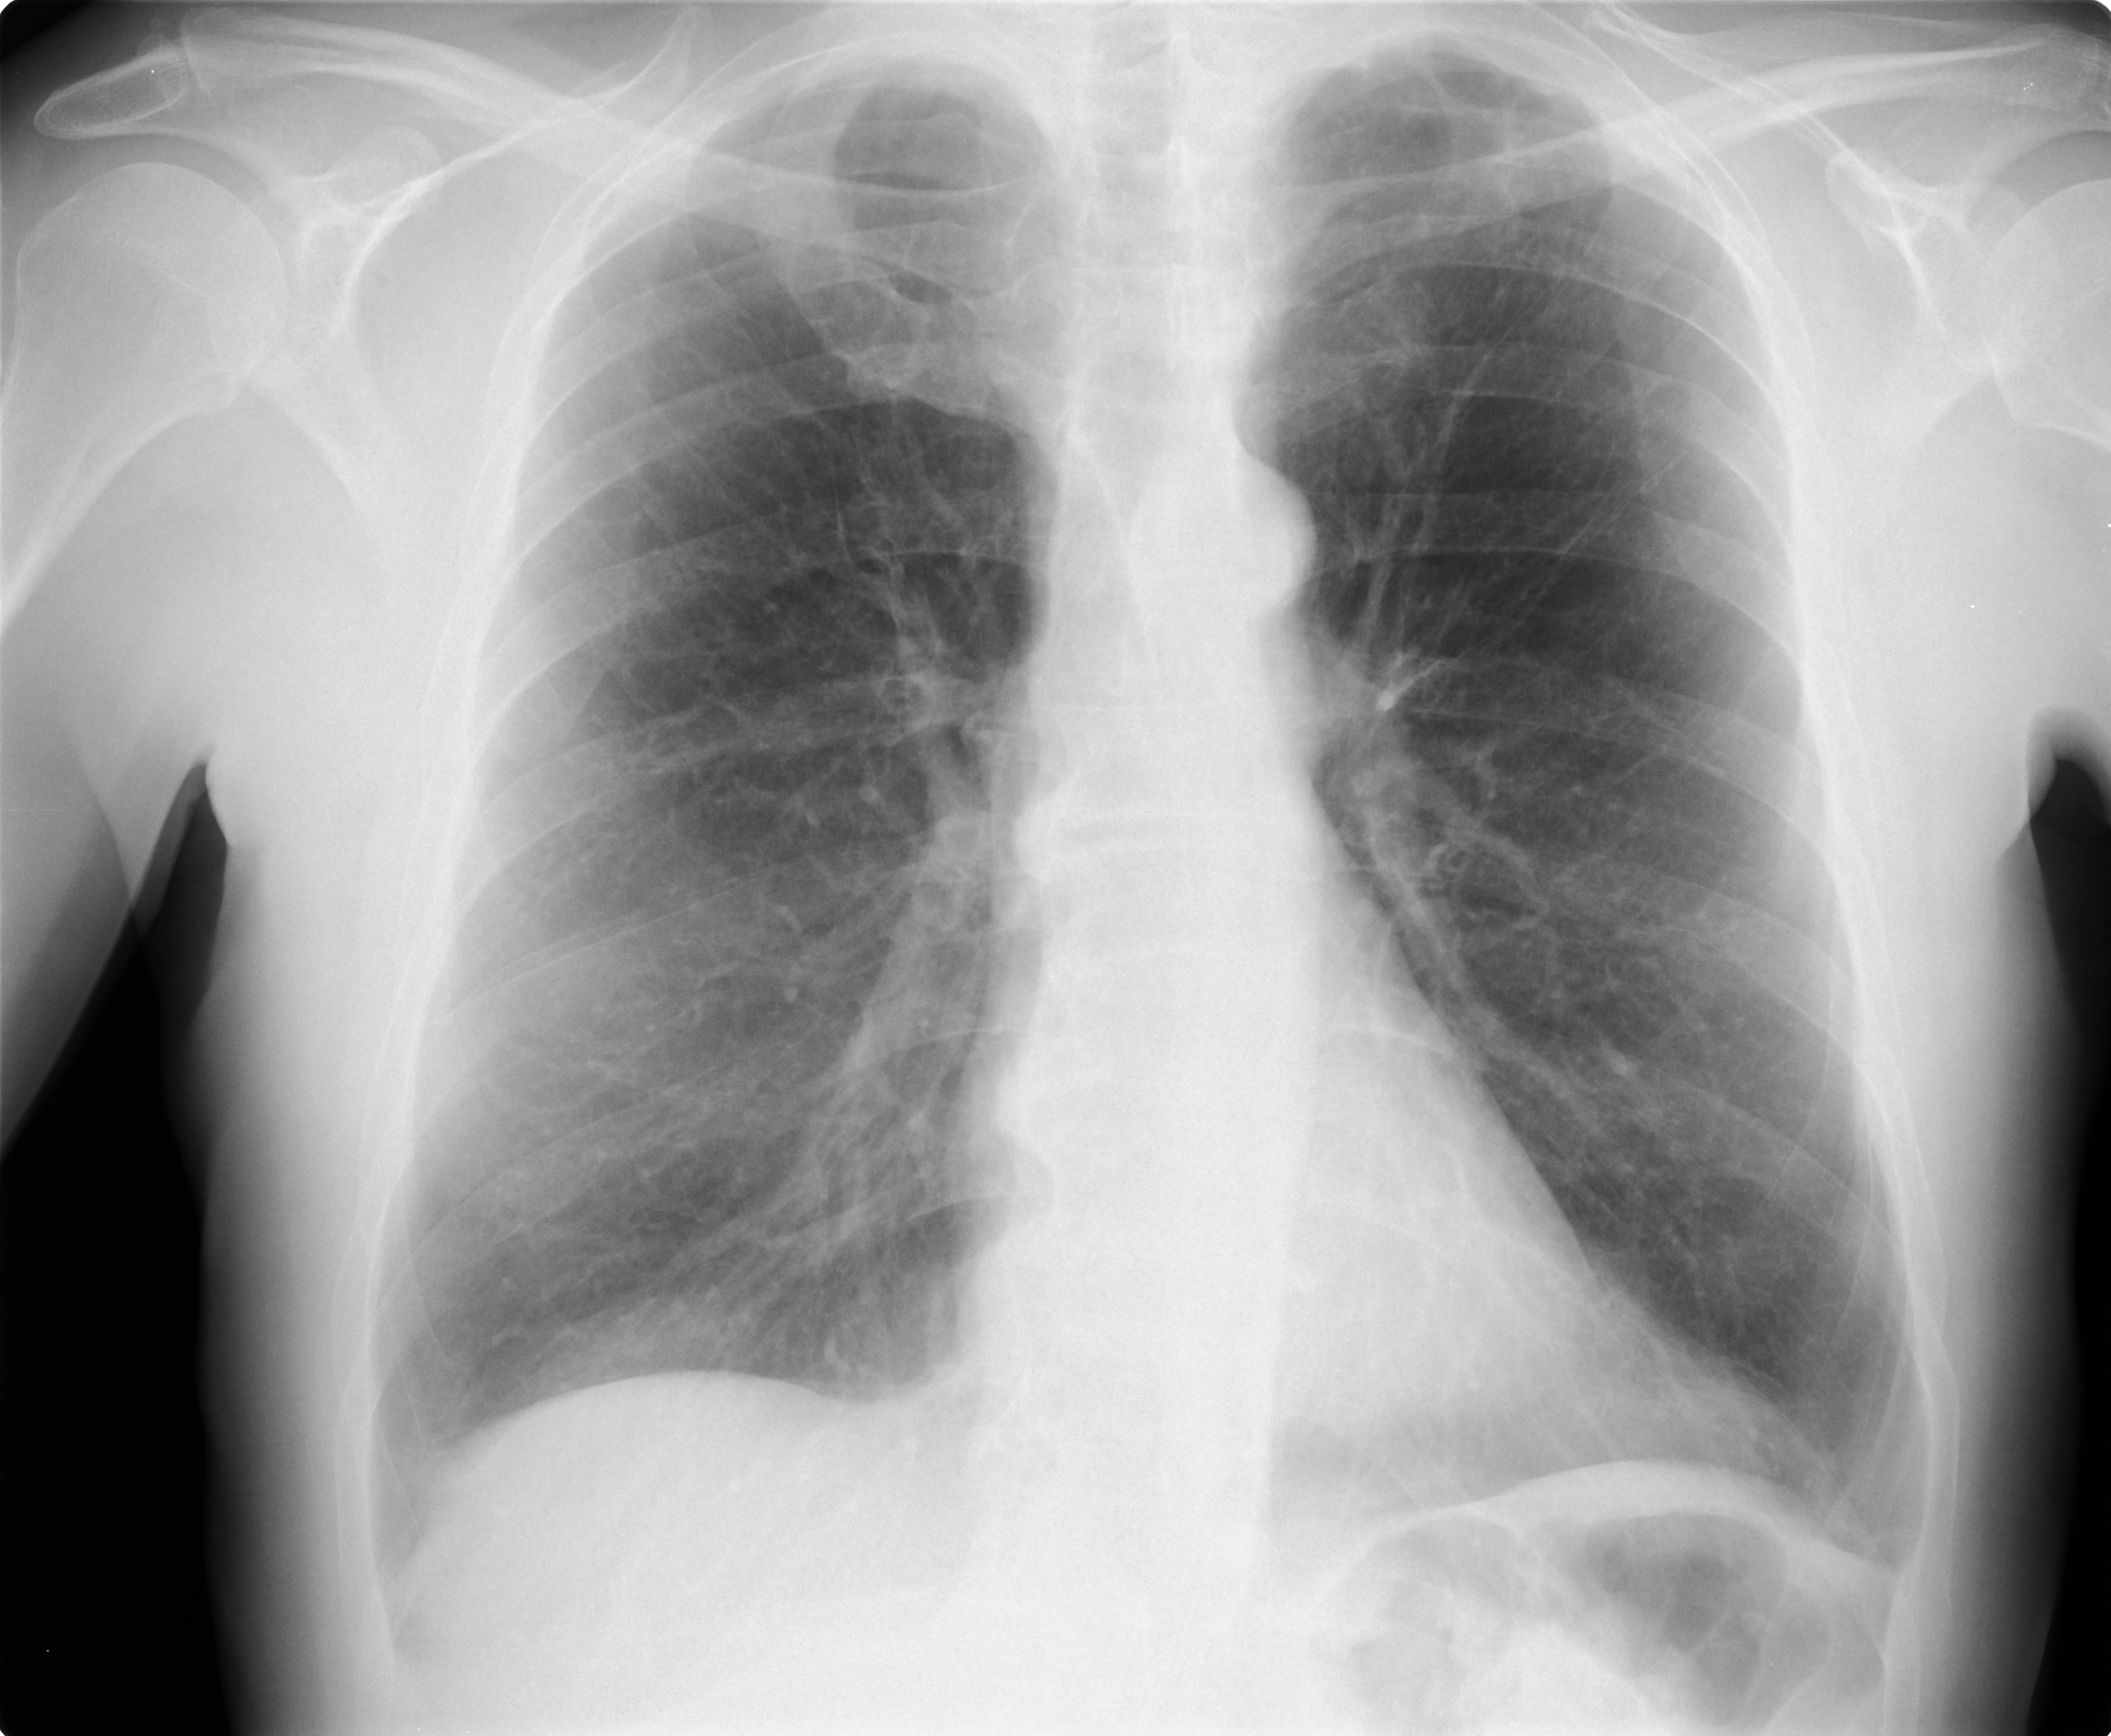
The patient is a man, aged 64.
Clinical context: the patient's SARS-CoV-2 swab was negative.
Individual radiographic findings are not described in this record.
This is a radiograph of the chest.
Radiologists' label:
No apparent lung abnormality.